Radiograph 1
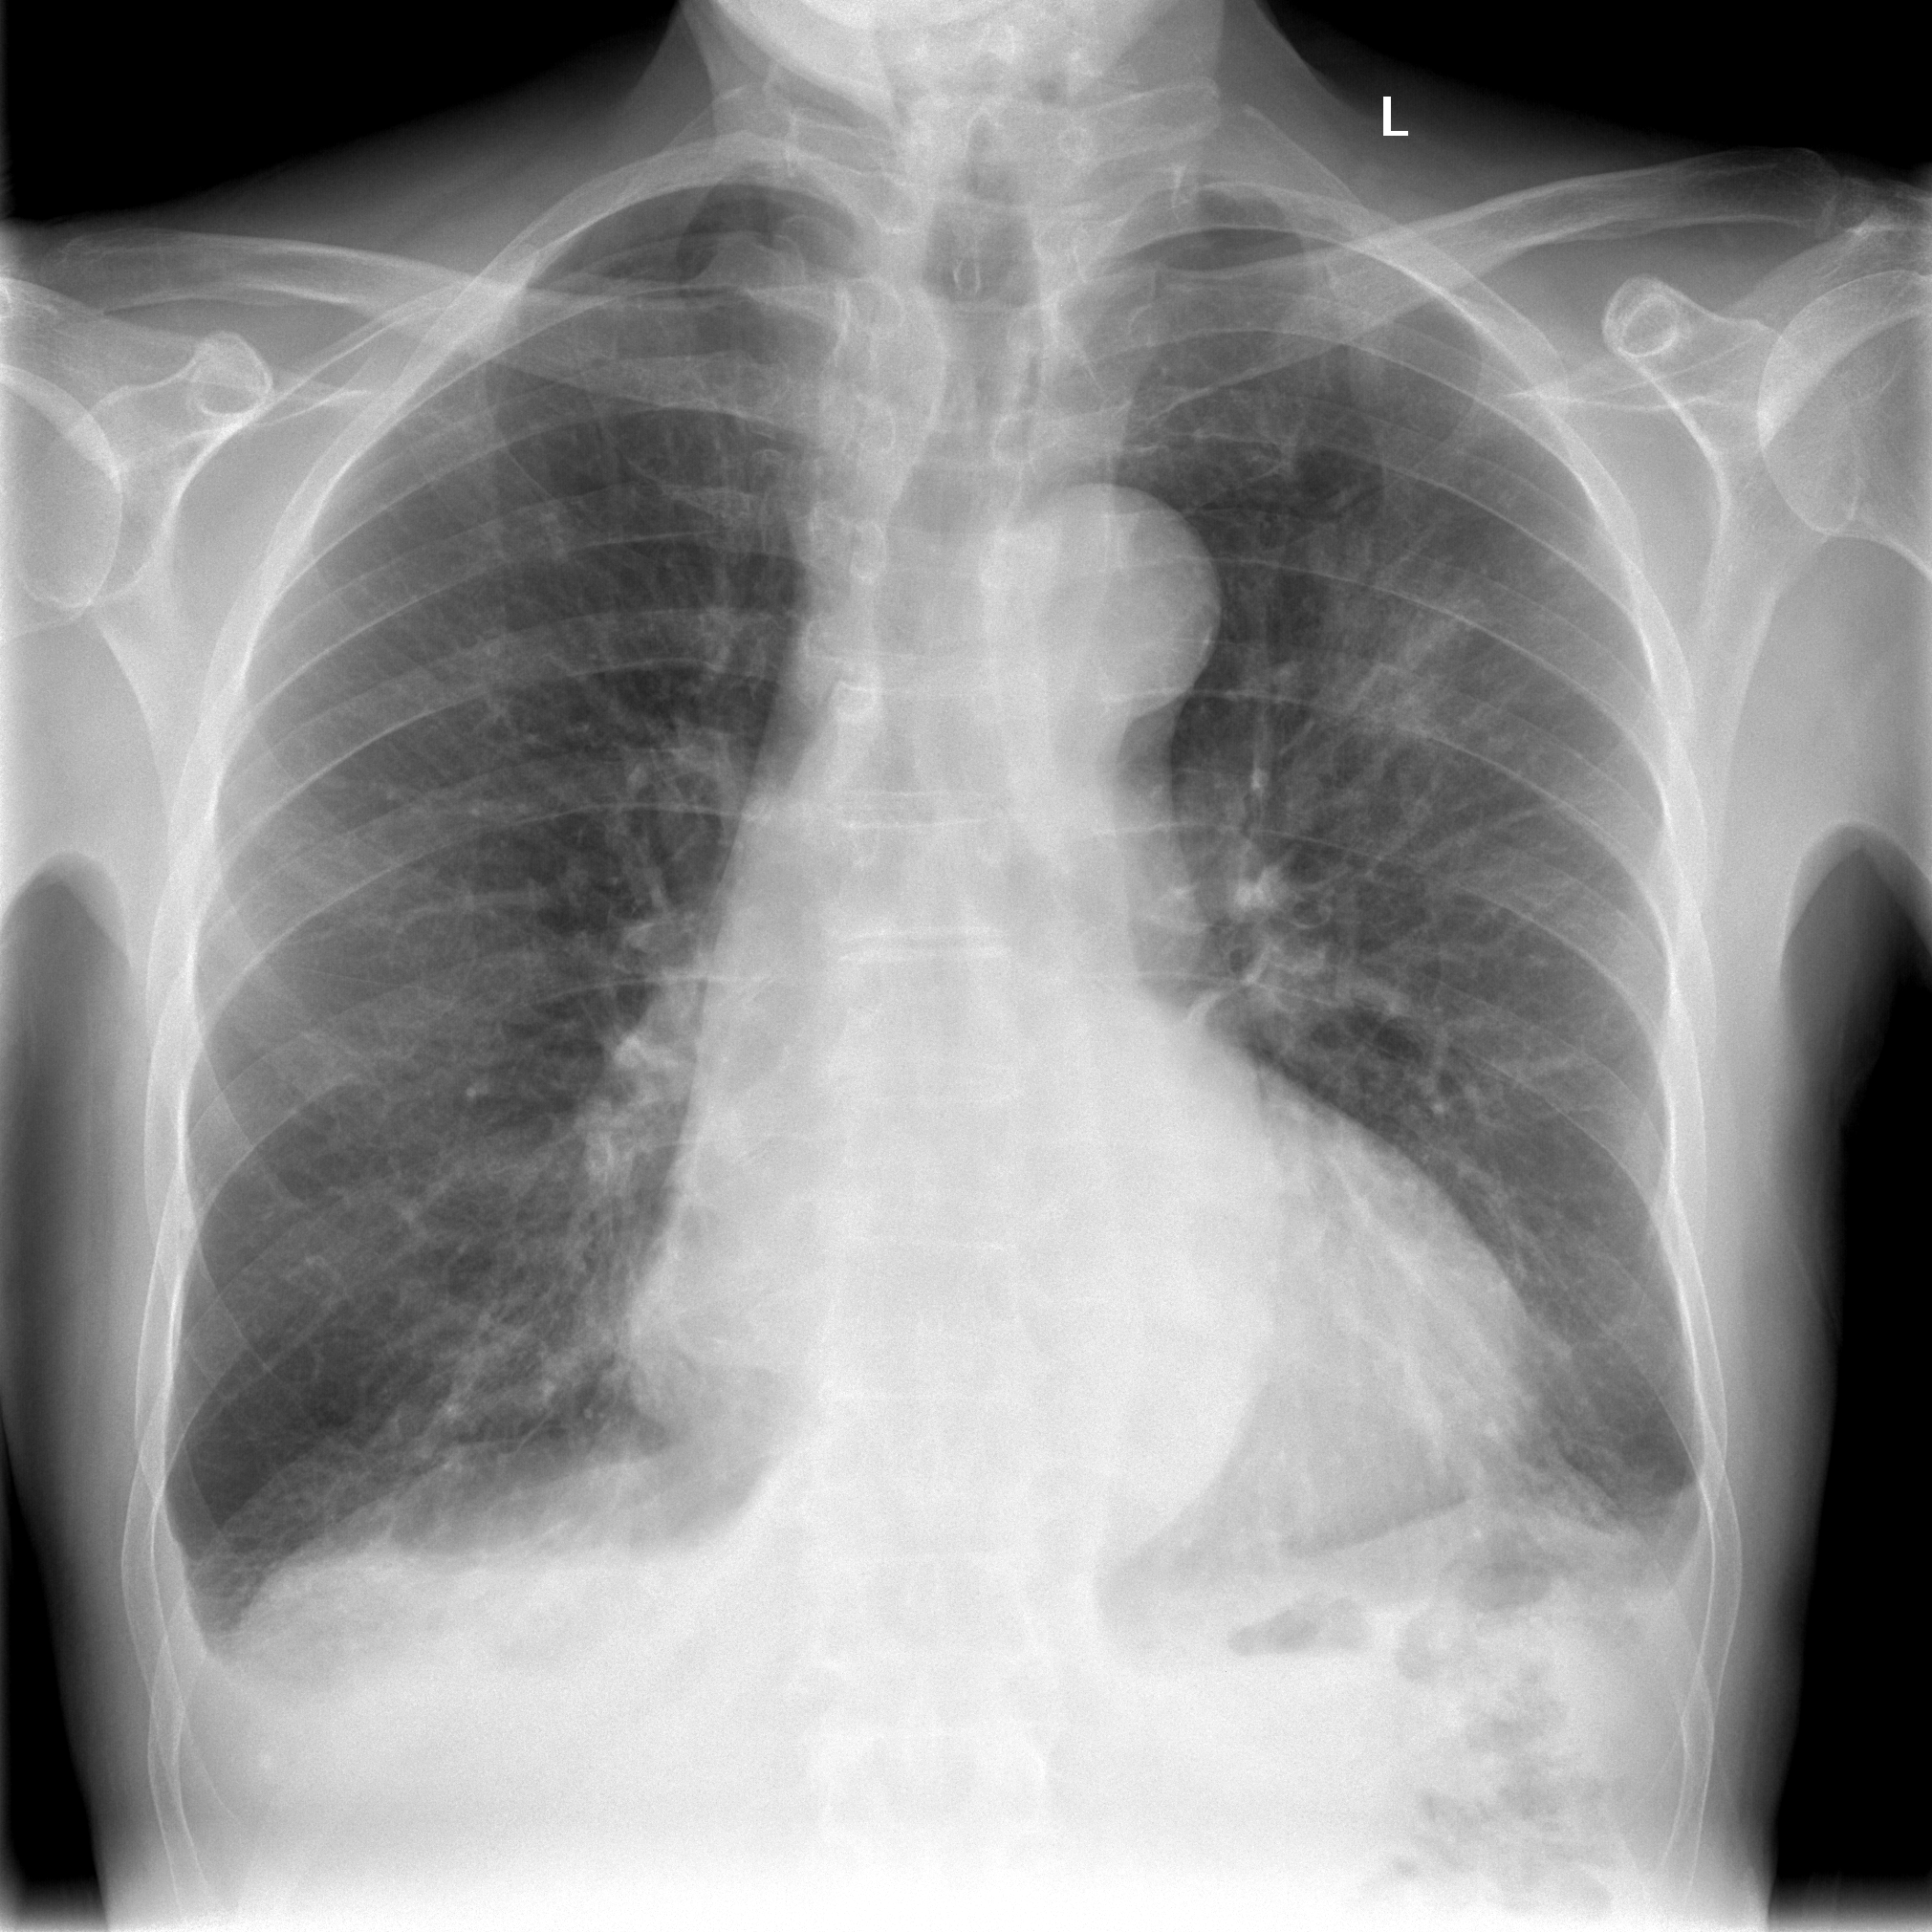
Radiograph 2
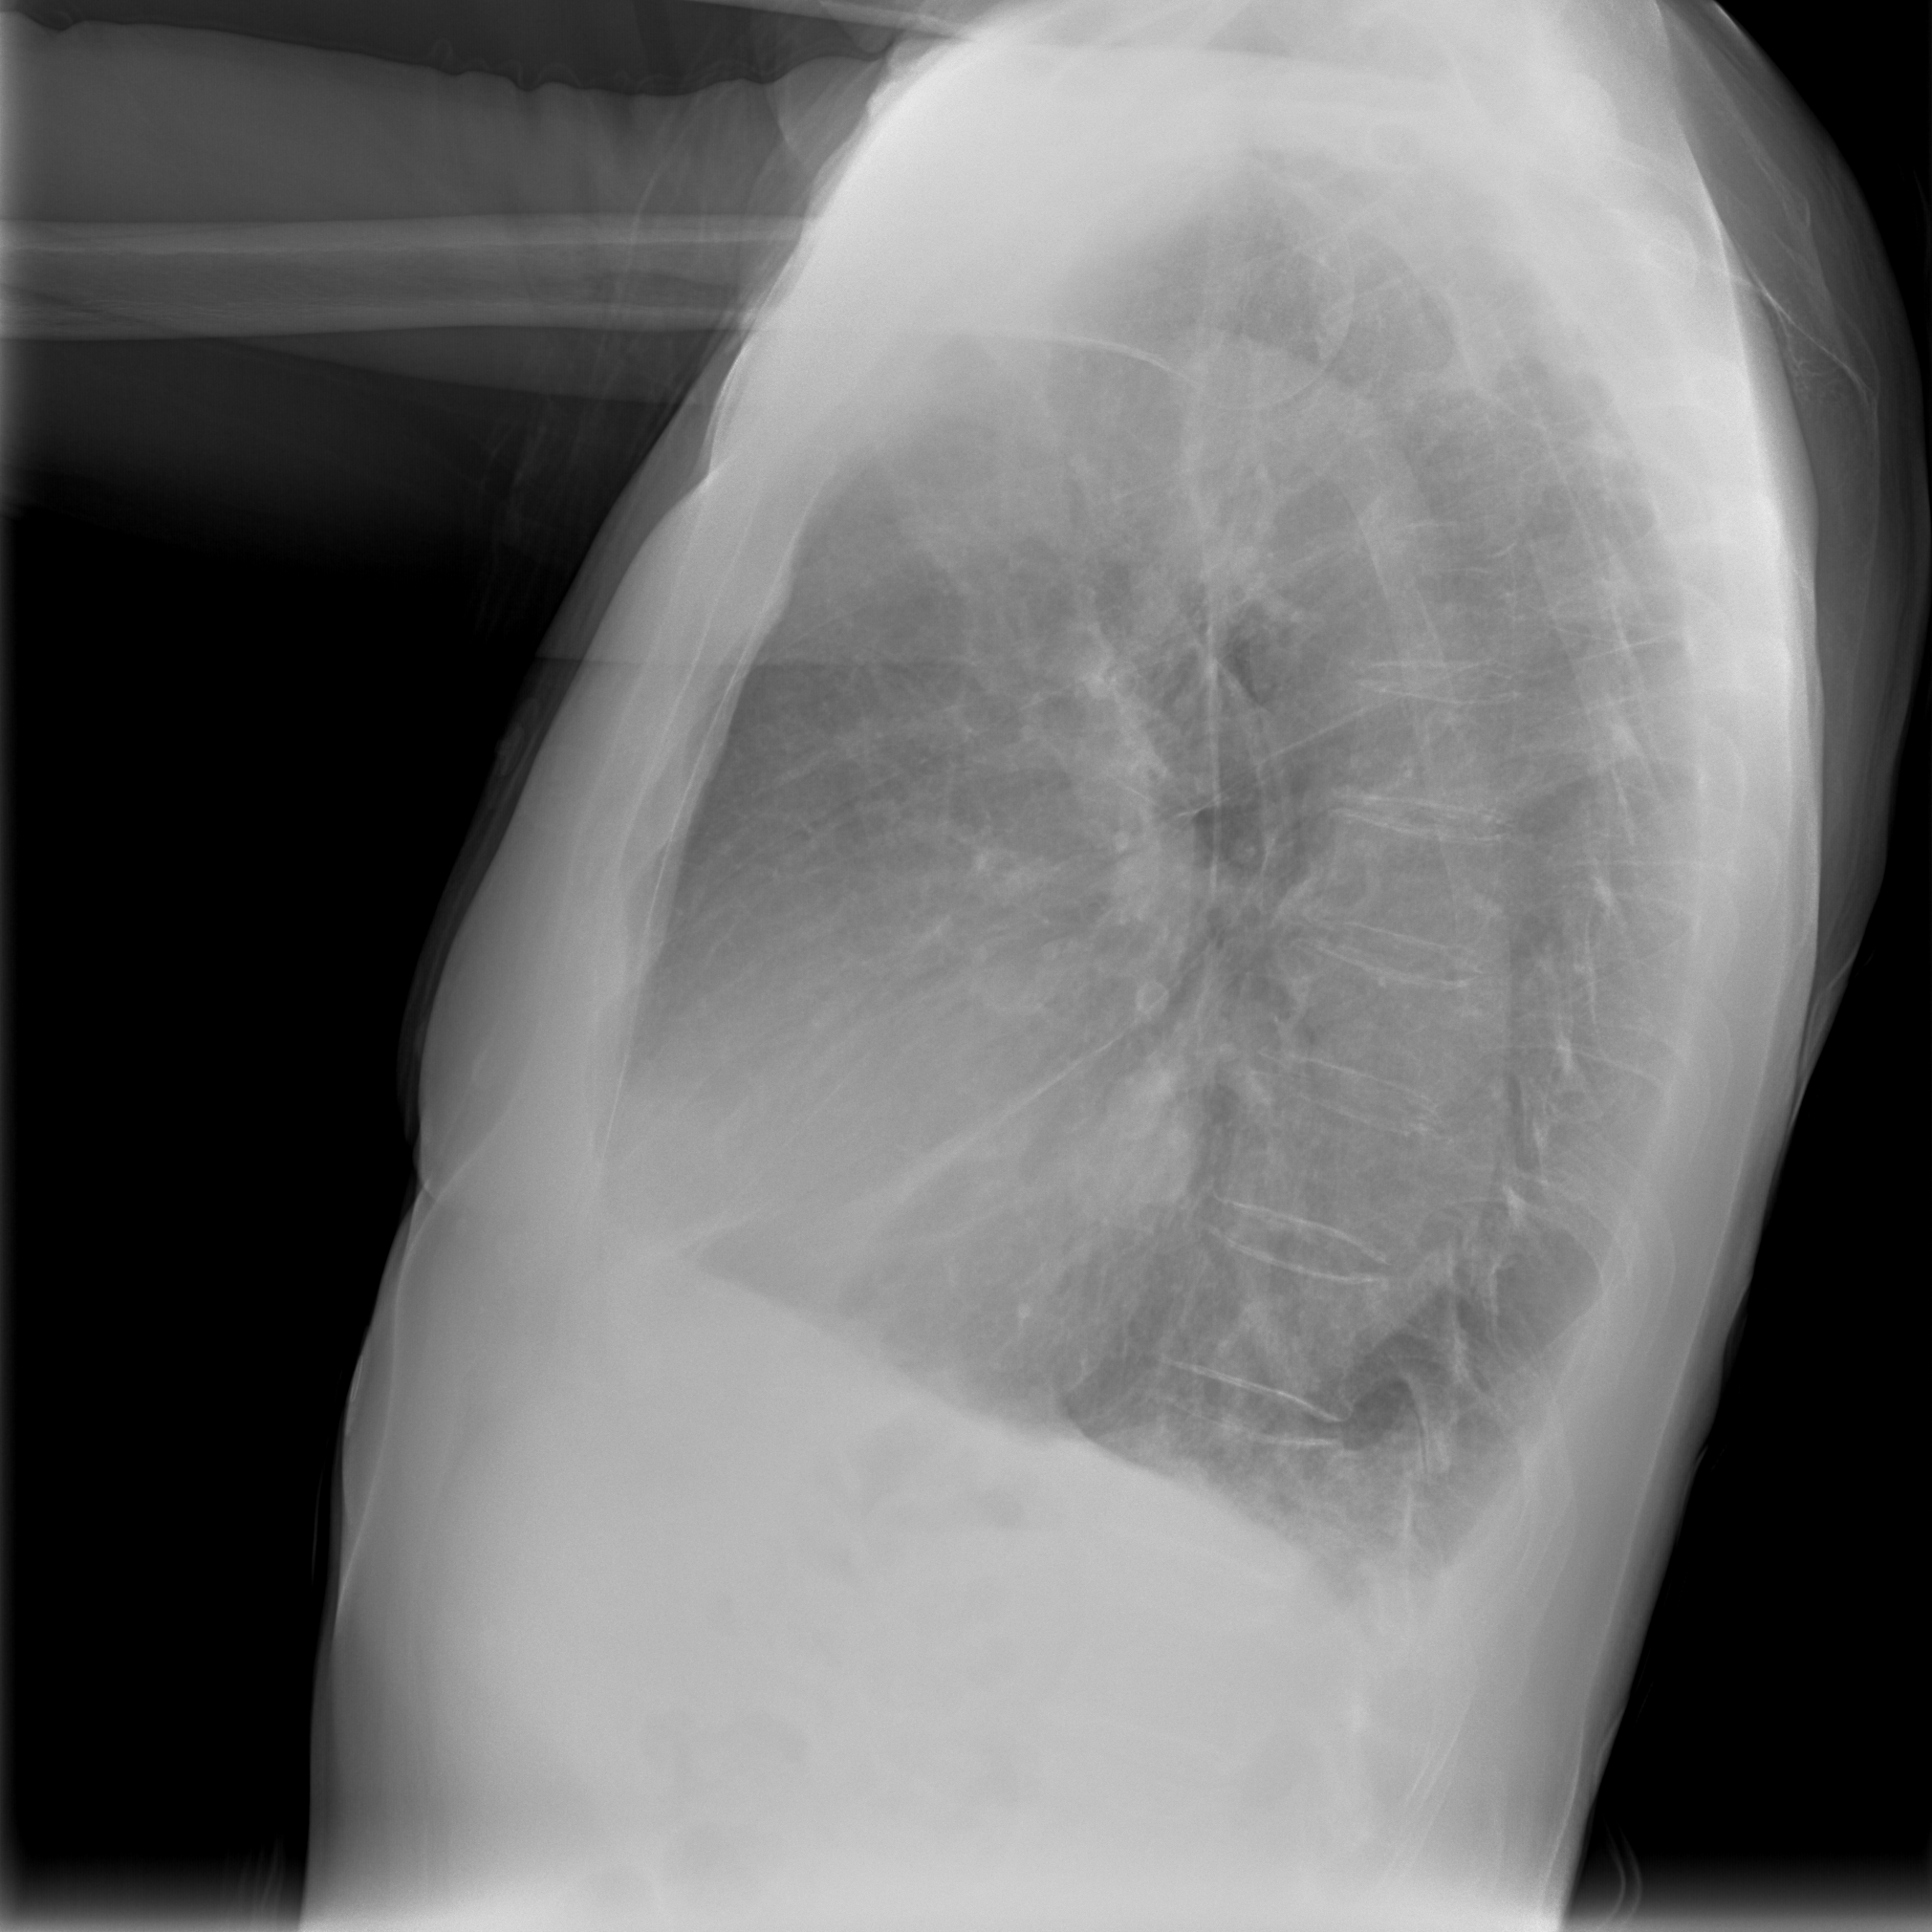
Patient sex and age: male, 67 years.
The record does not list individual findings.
Two chest films of the same patient: PA (Radiograph 1), lateral (Radiograph 2).
COVID-19 swab result:
Positive (virus detected).
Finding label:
Abnormal (finding recorded).